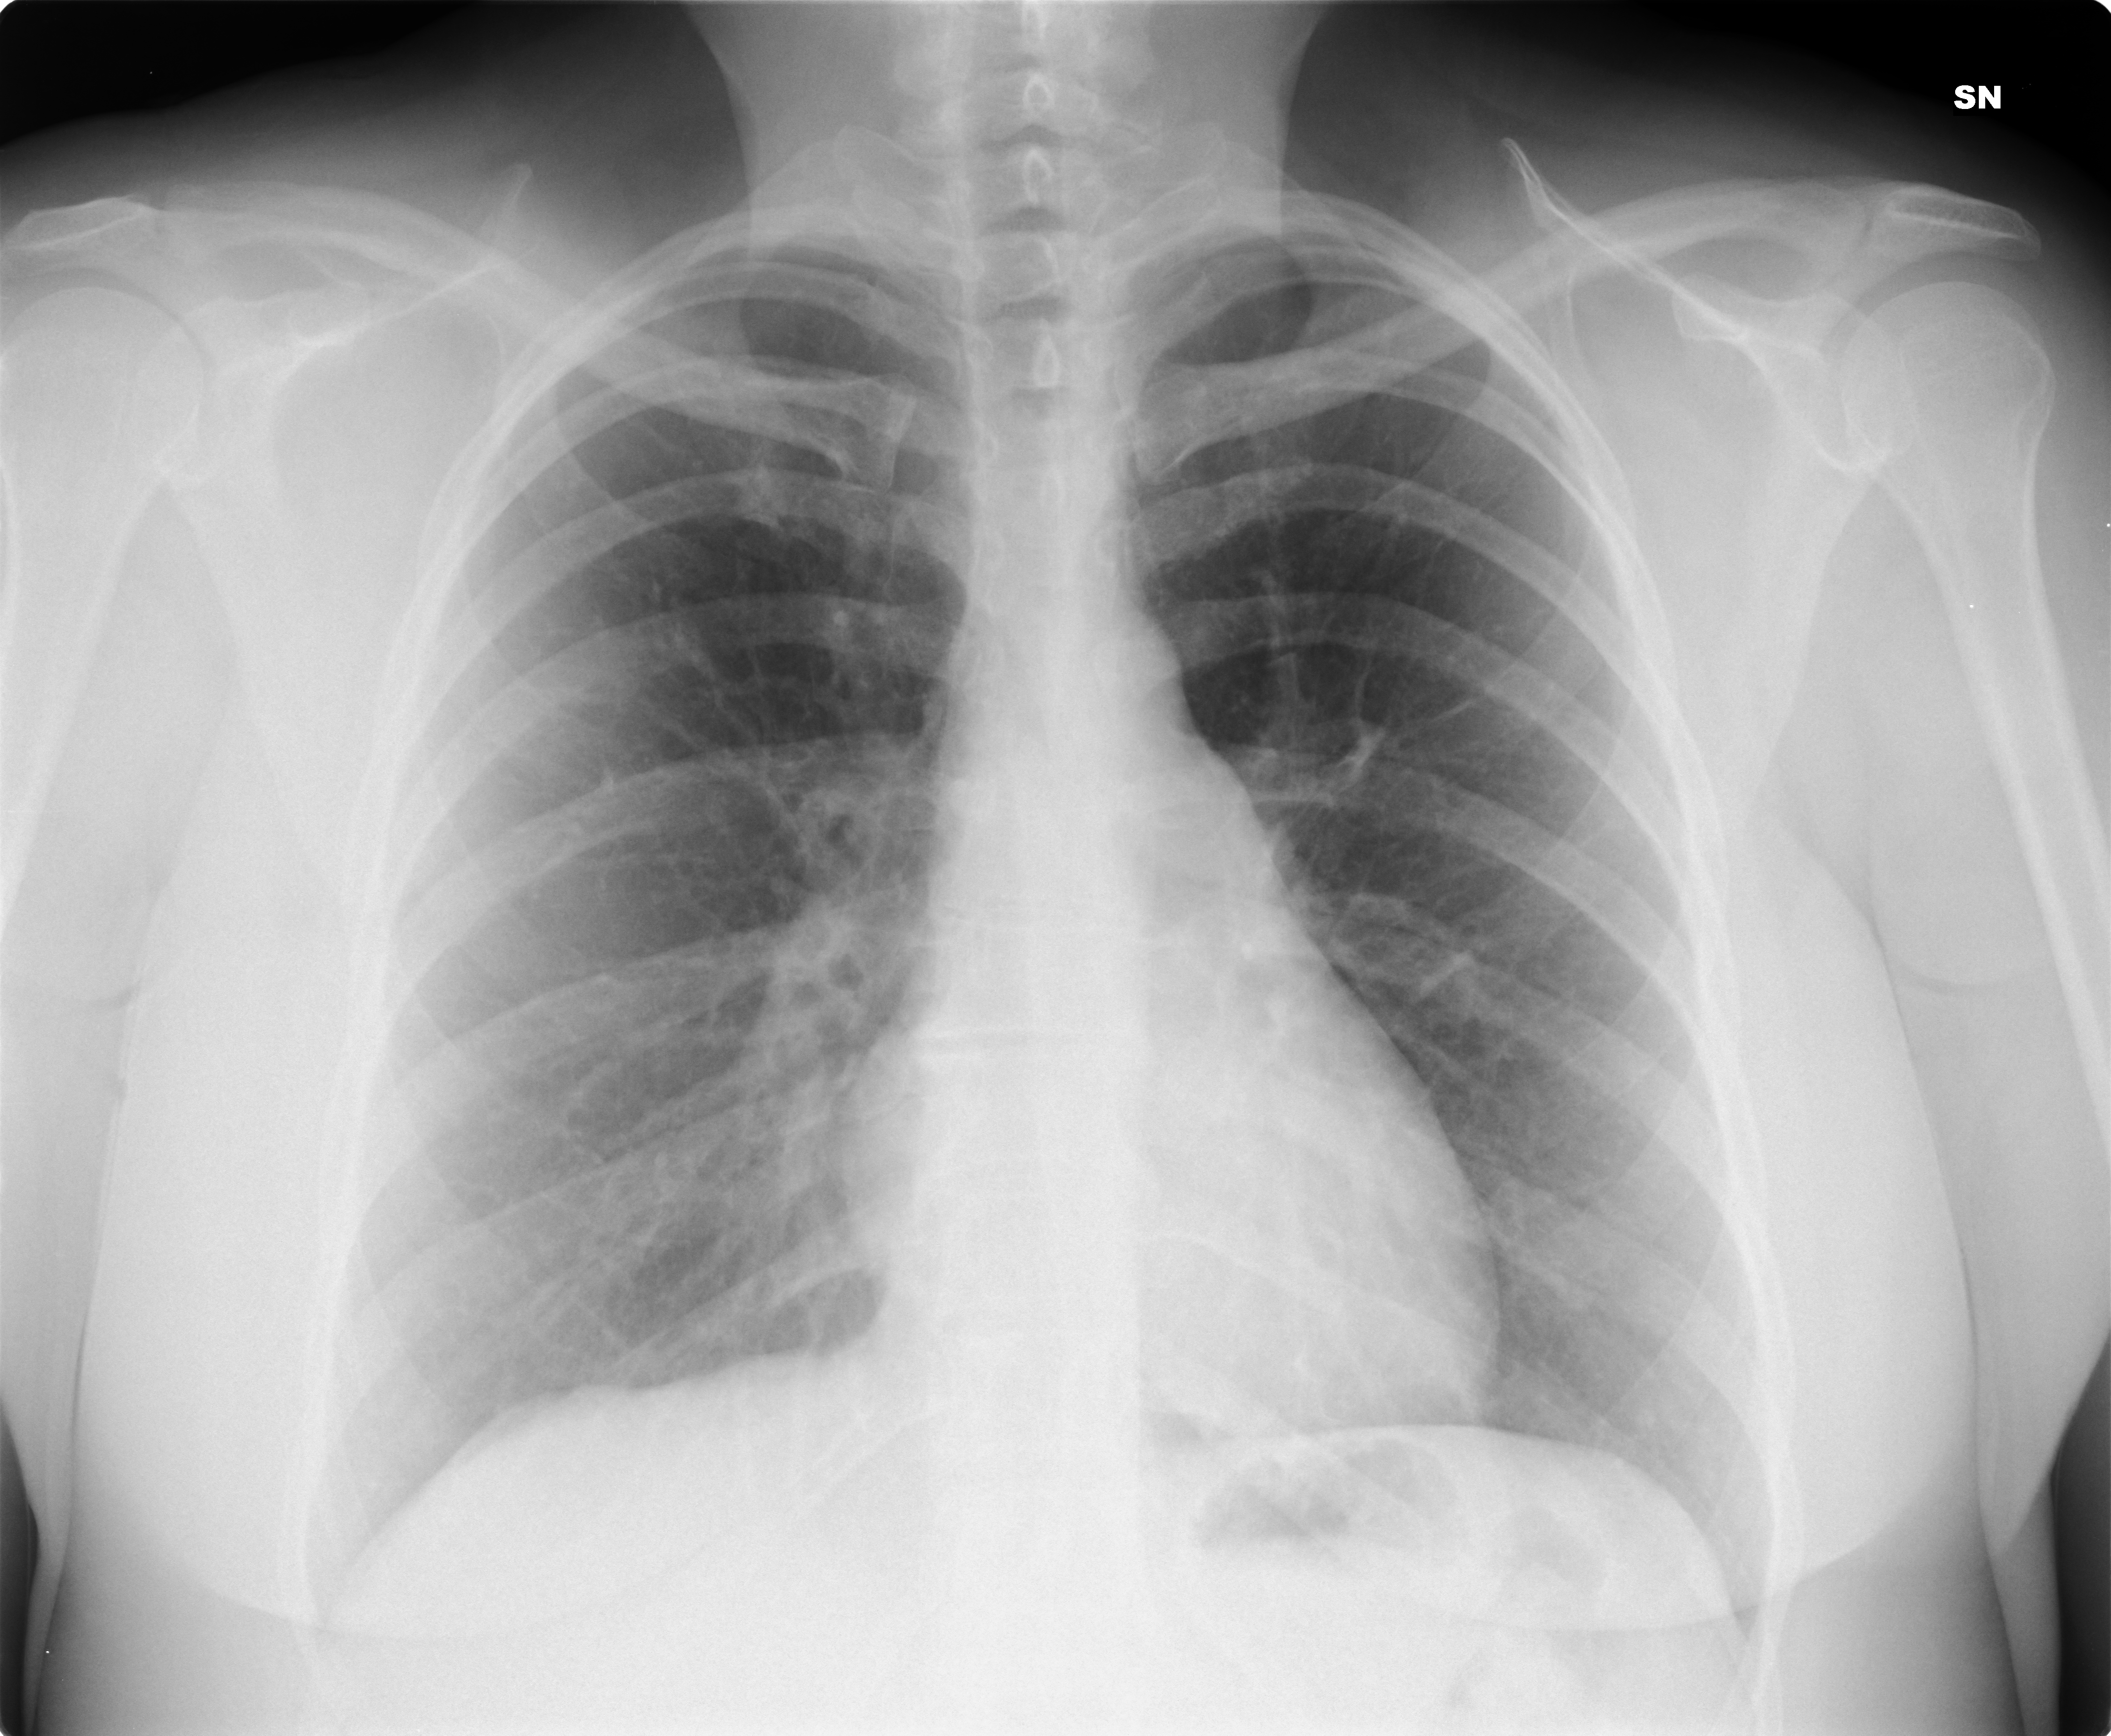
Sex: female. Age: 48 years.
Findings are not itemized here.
Chest radiograph.
COVID-19 swab result:
Negative.
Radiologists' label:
No apparent lung pathology.